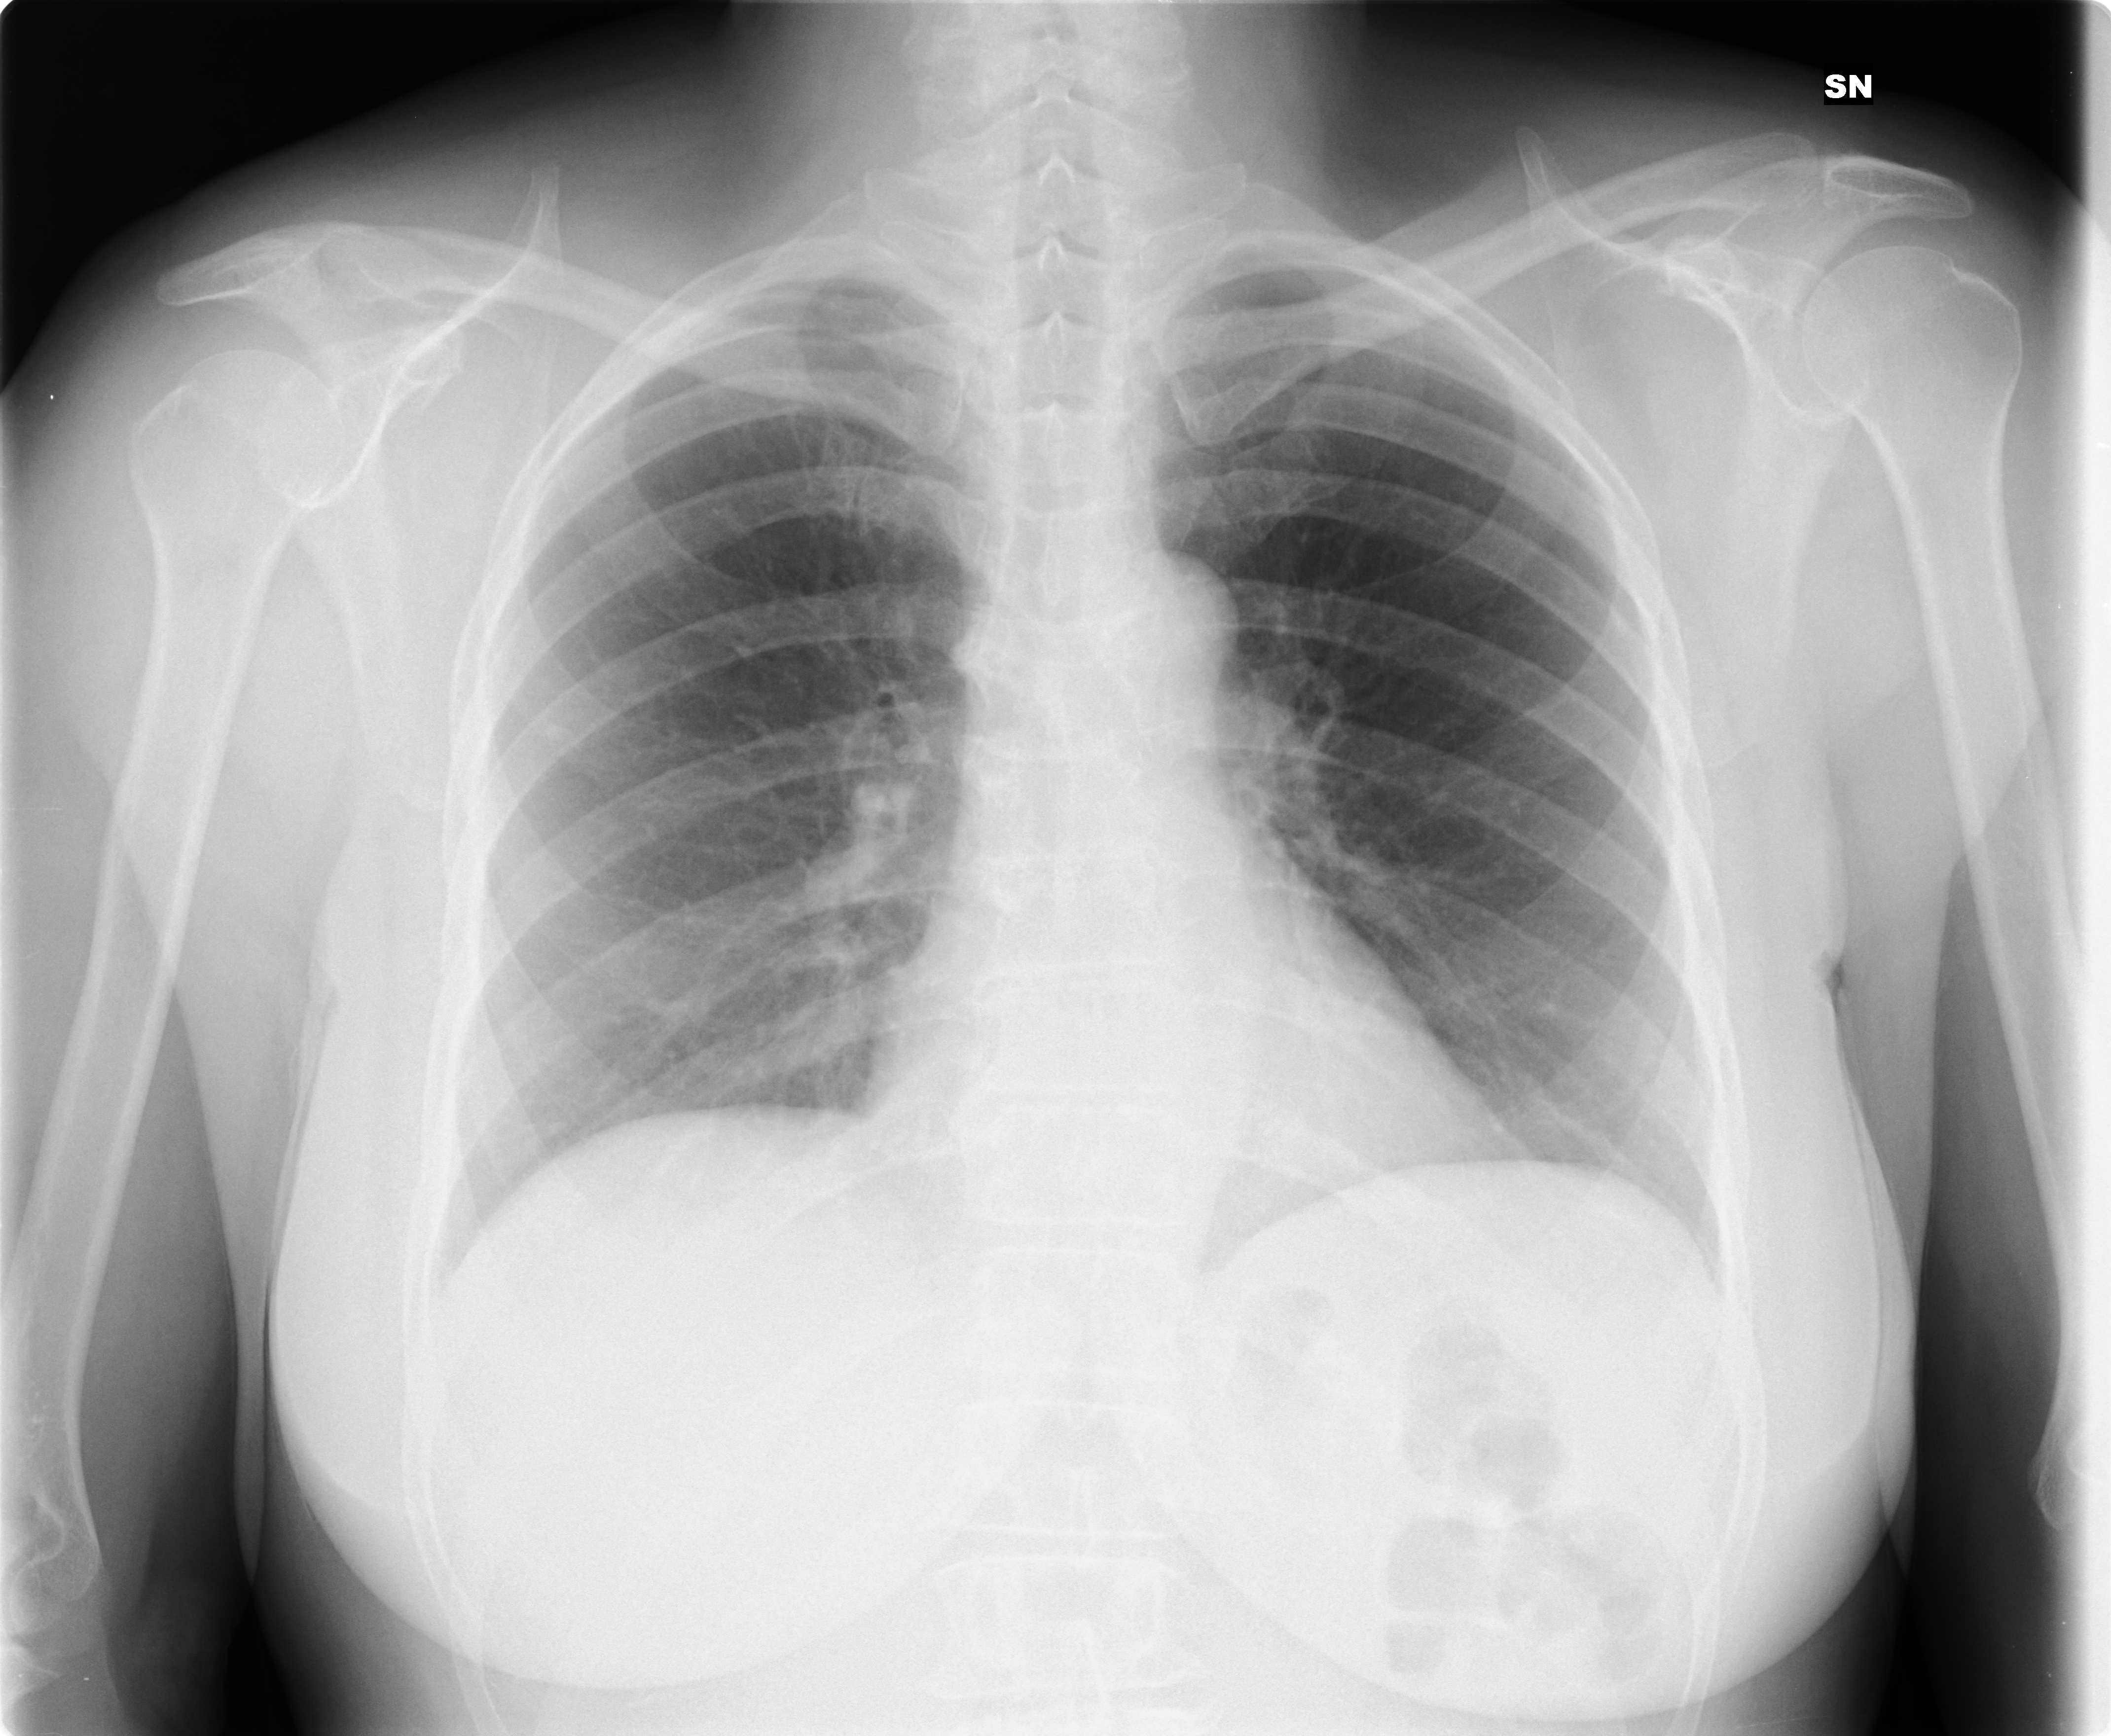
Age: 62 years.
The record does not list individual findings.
{"exam": "chest radiograph", "sex": "female", "radiologist_review": "no apparent lung pathology", "covid19_swab": "negative (virus not detected)"}